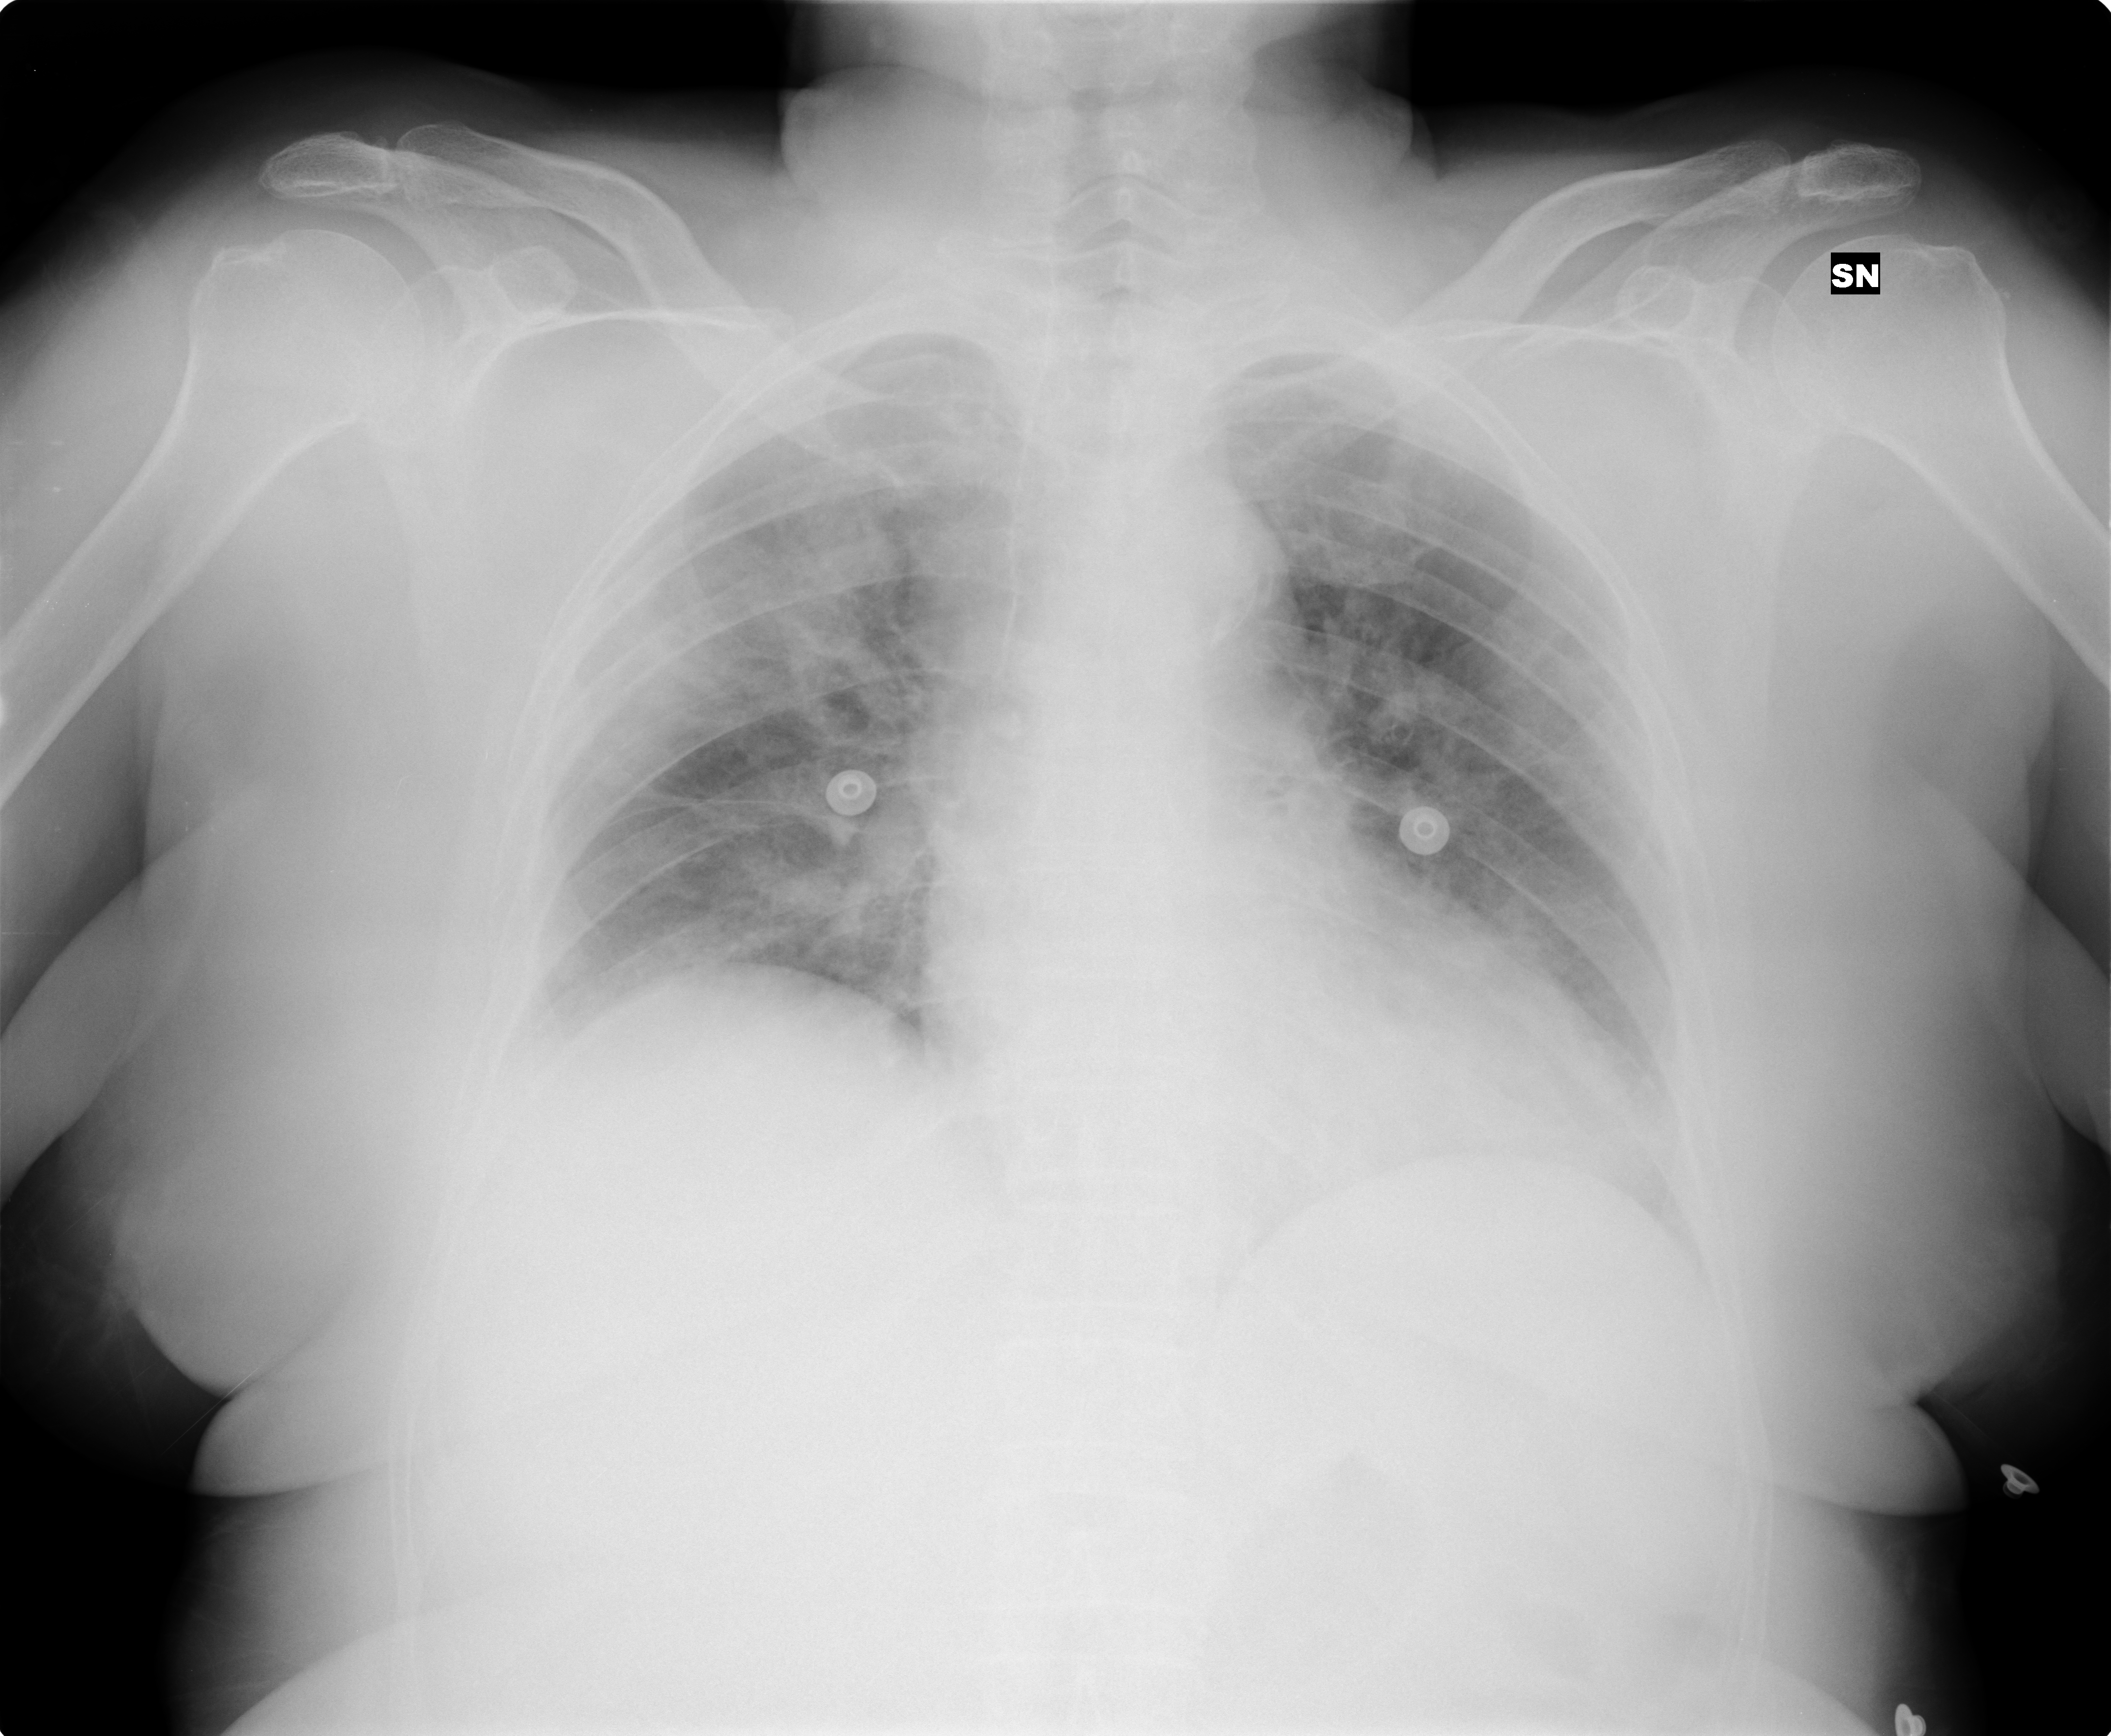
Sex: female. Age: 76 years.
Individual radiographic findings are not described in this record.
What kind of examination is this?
Examination: chest radiograph.
The patient's COVID-19 swab test came back positive.
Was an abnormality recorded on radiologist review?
Yes. Radiologists recorded an abnormal finding.